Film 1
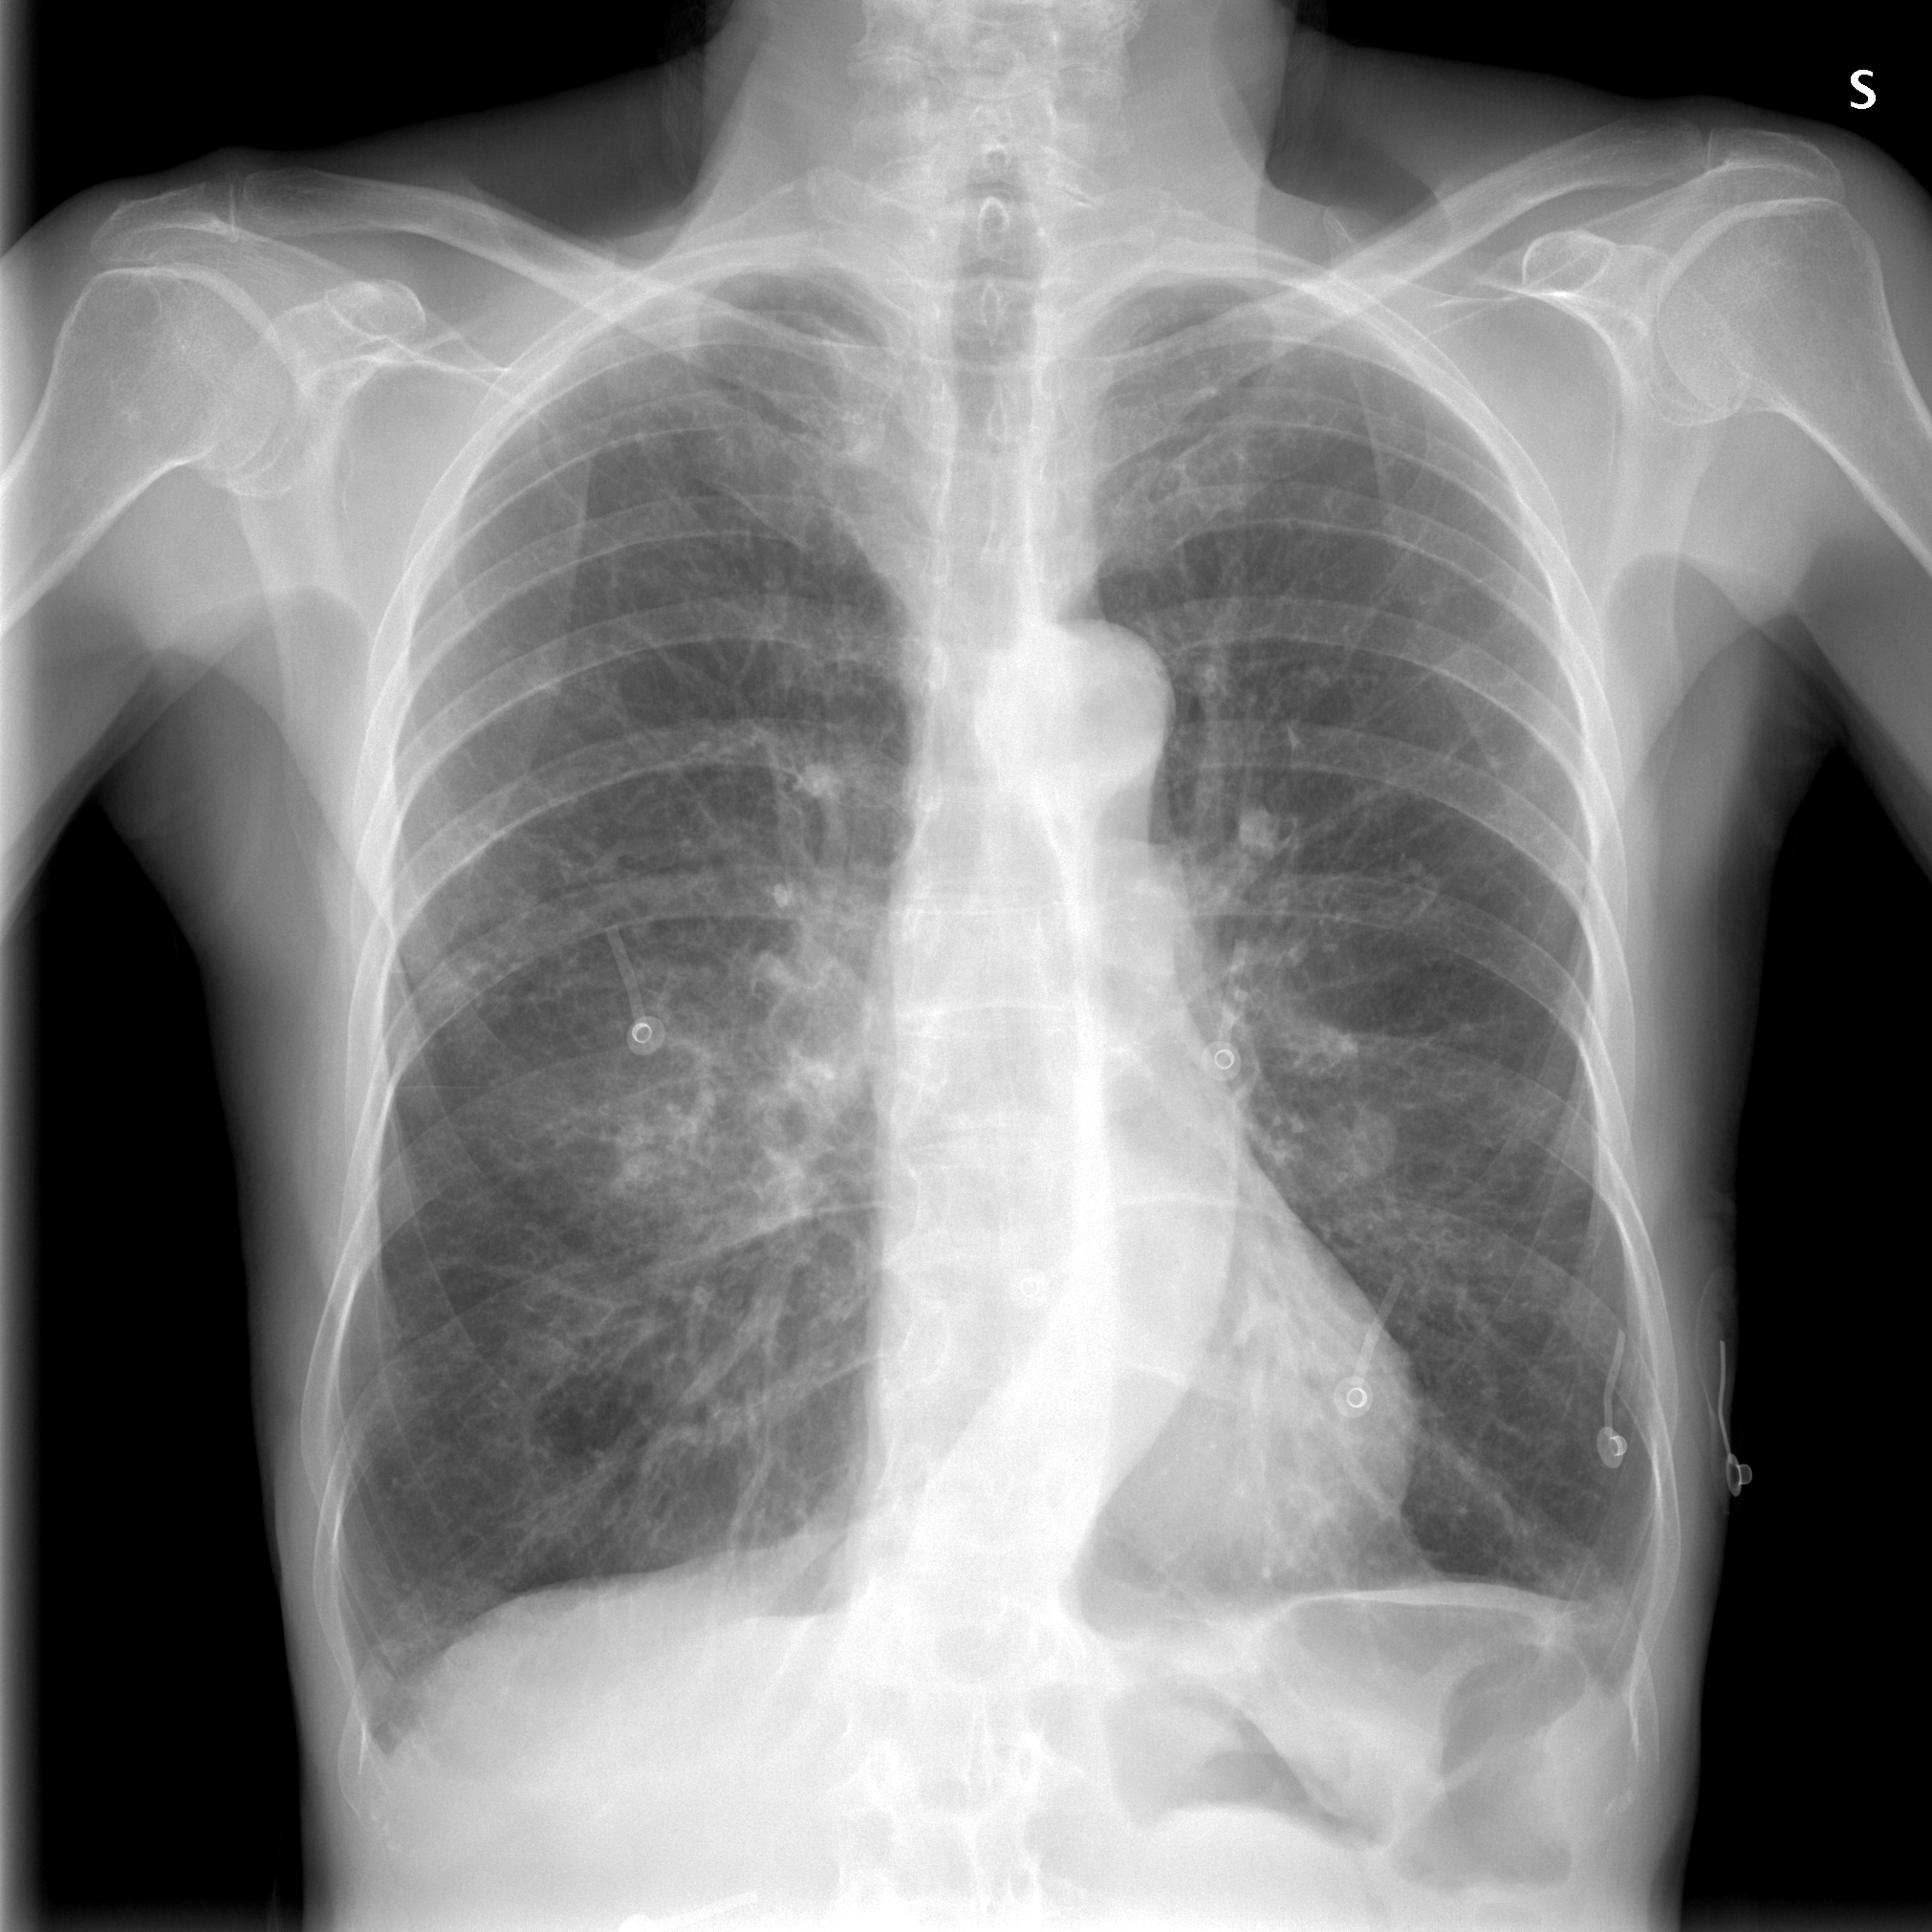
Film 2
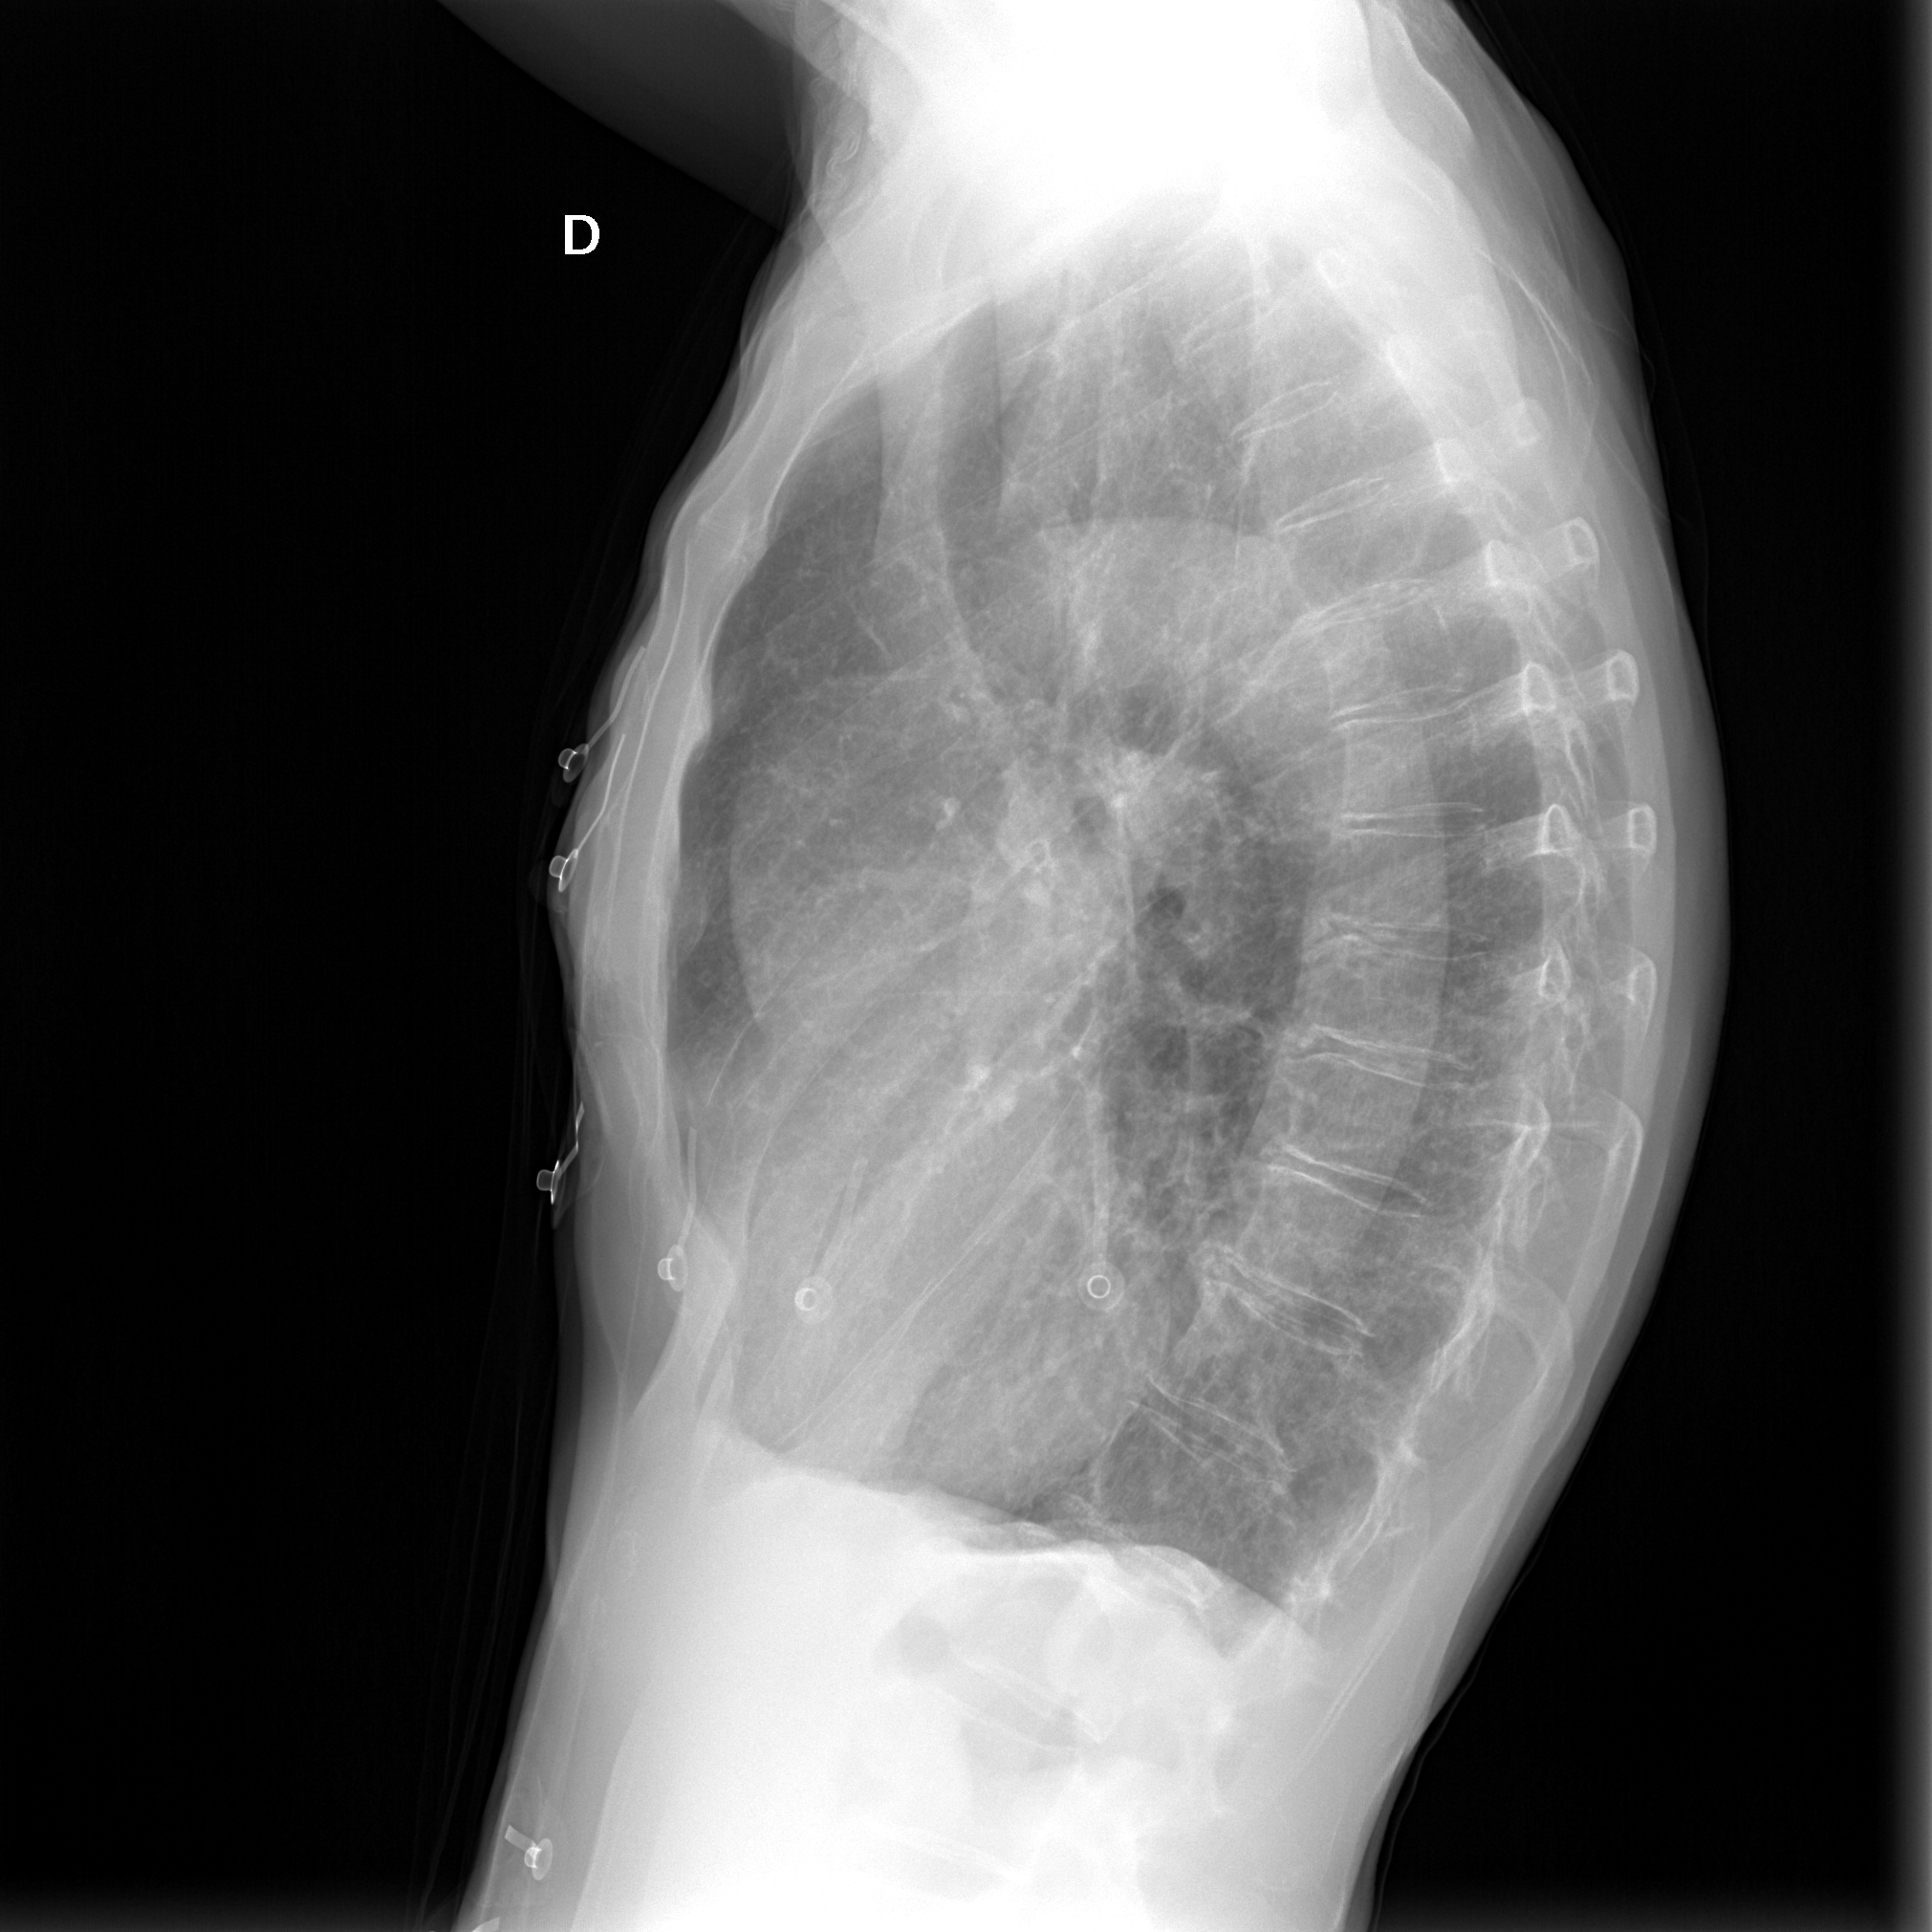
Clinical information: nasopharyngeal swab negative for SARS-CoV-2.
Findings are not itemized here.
Study: CXR
View: PA (Film 1), lateral (Film 2)
Finding label: radiological finding recorded